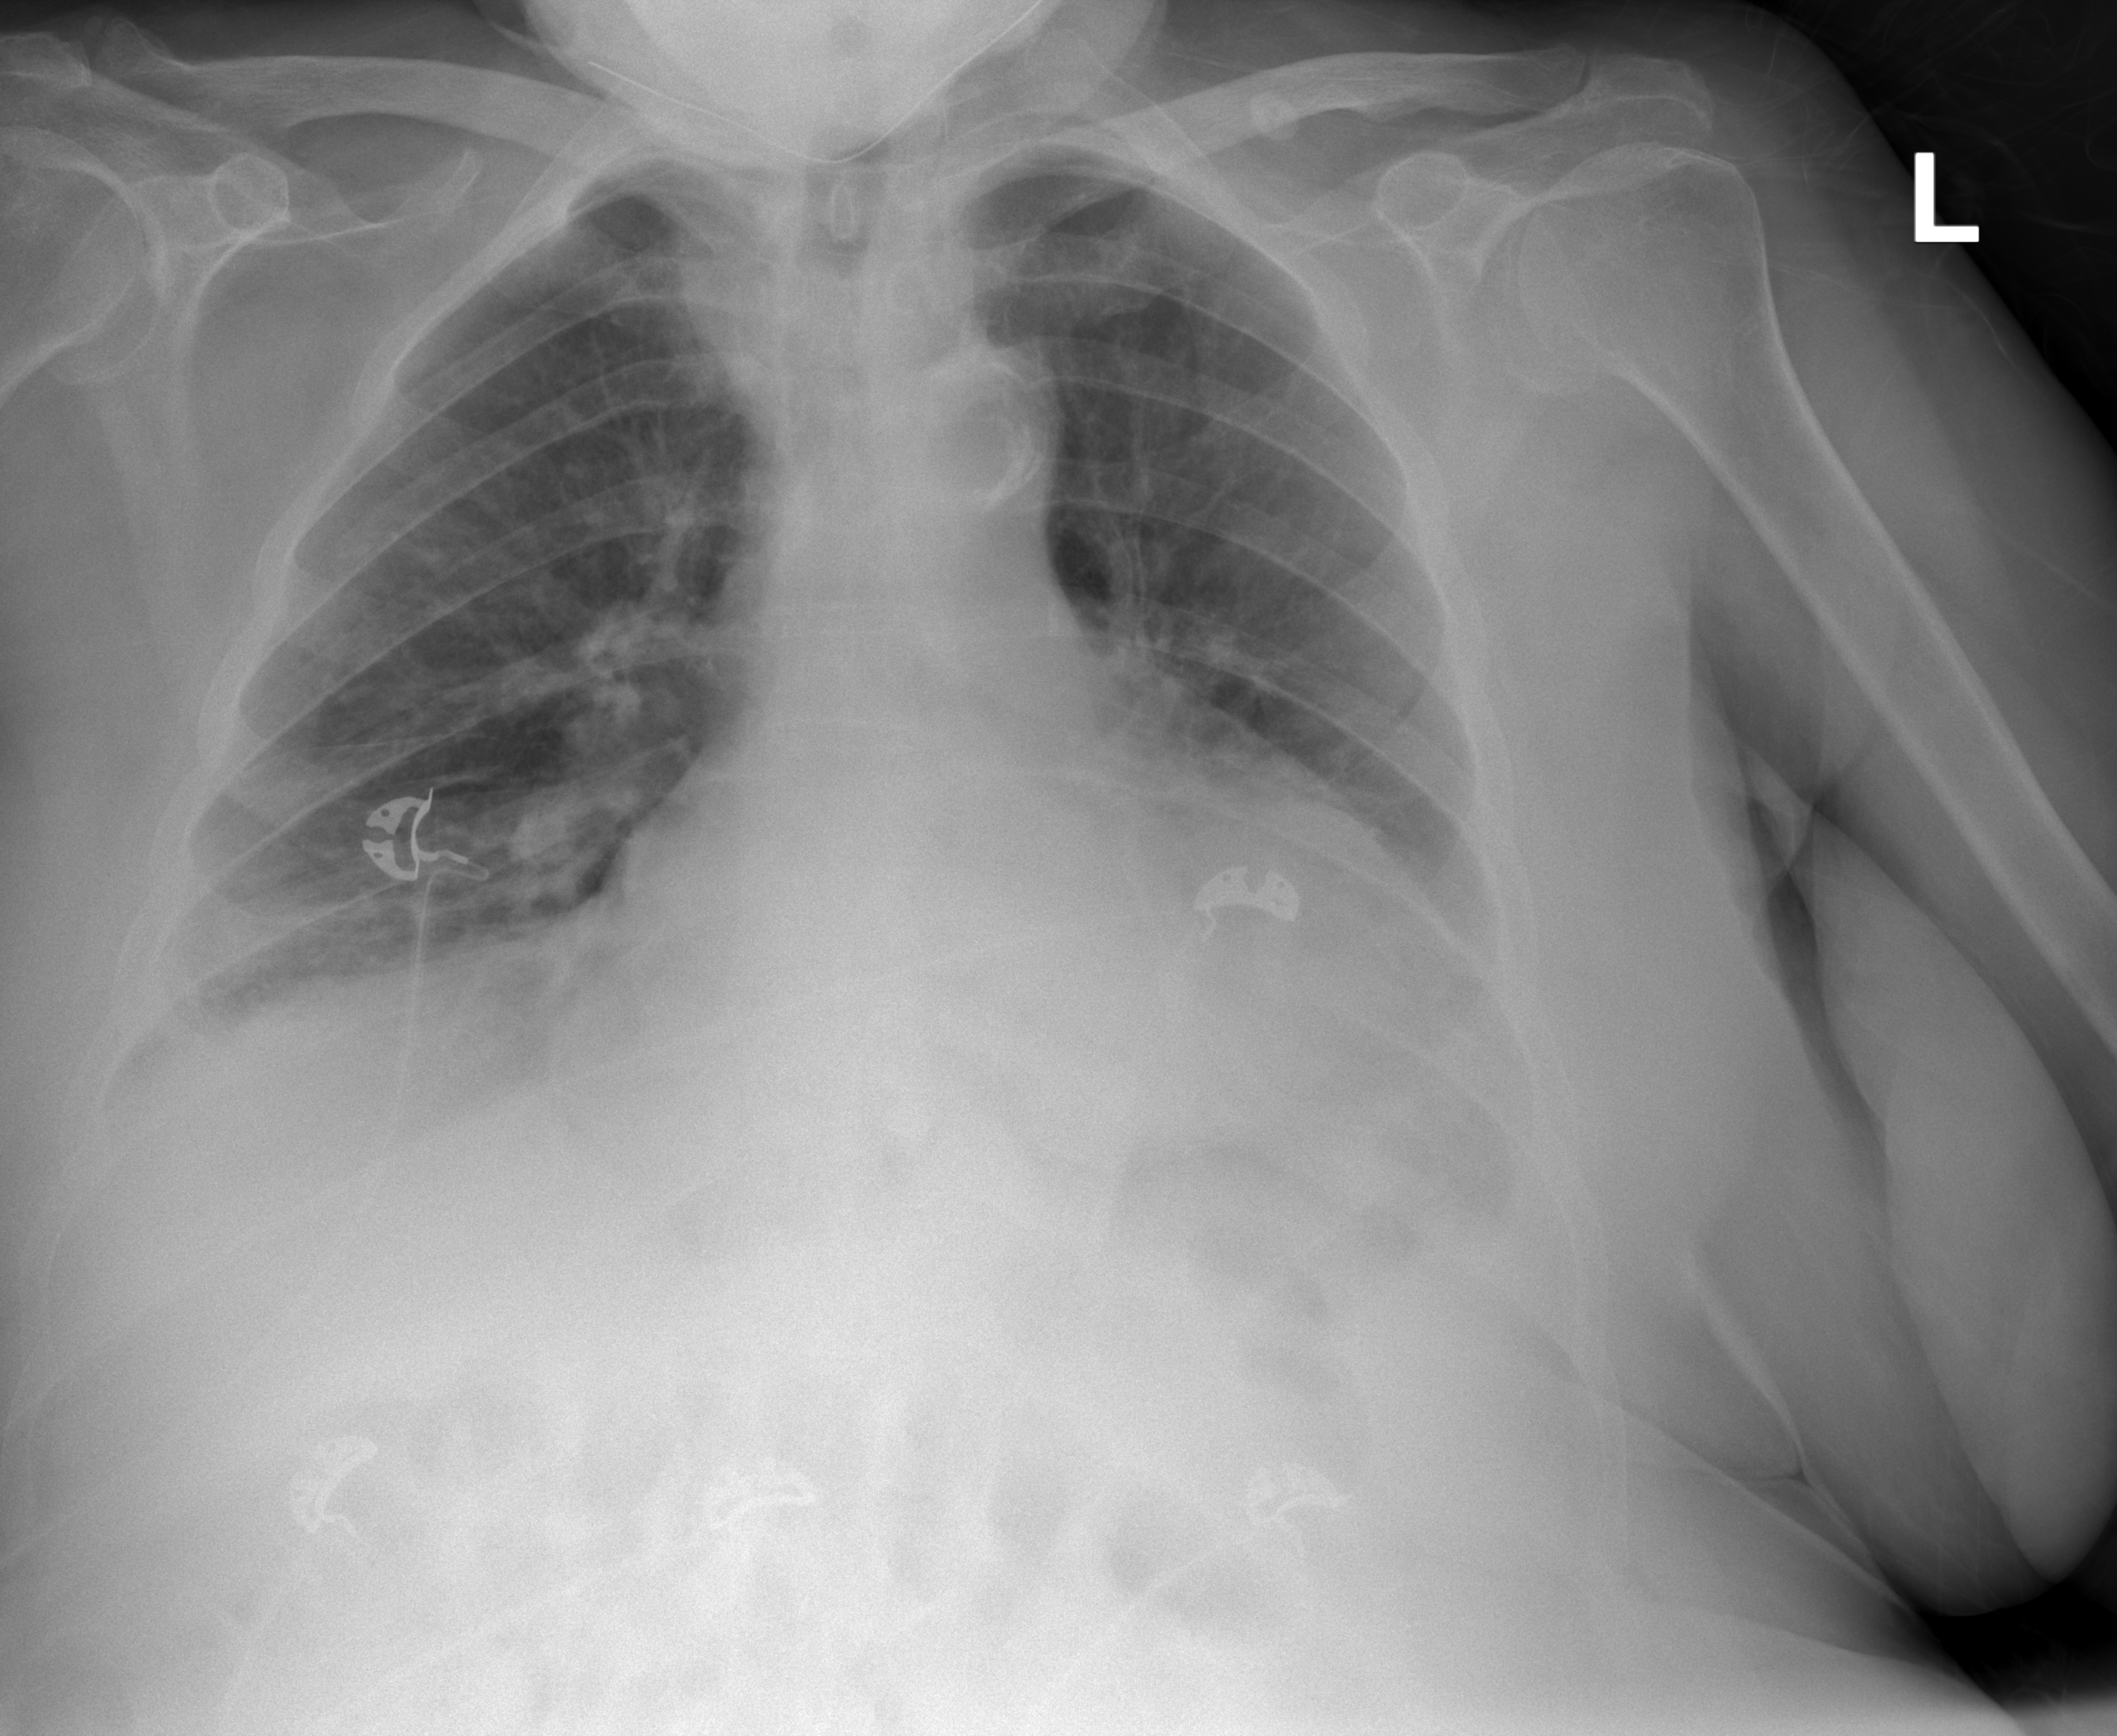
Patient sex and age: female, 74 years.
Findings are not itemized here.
CXR, AP.
The nasopharyngeal swab was positive for SARS-CoV-2.